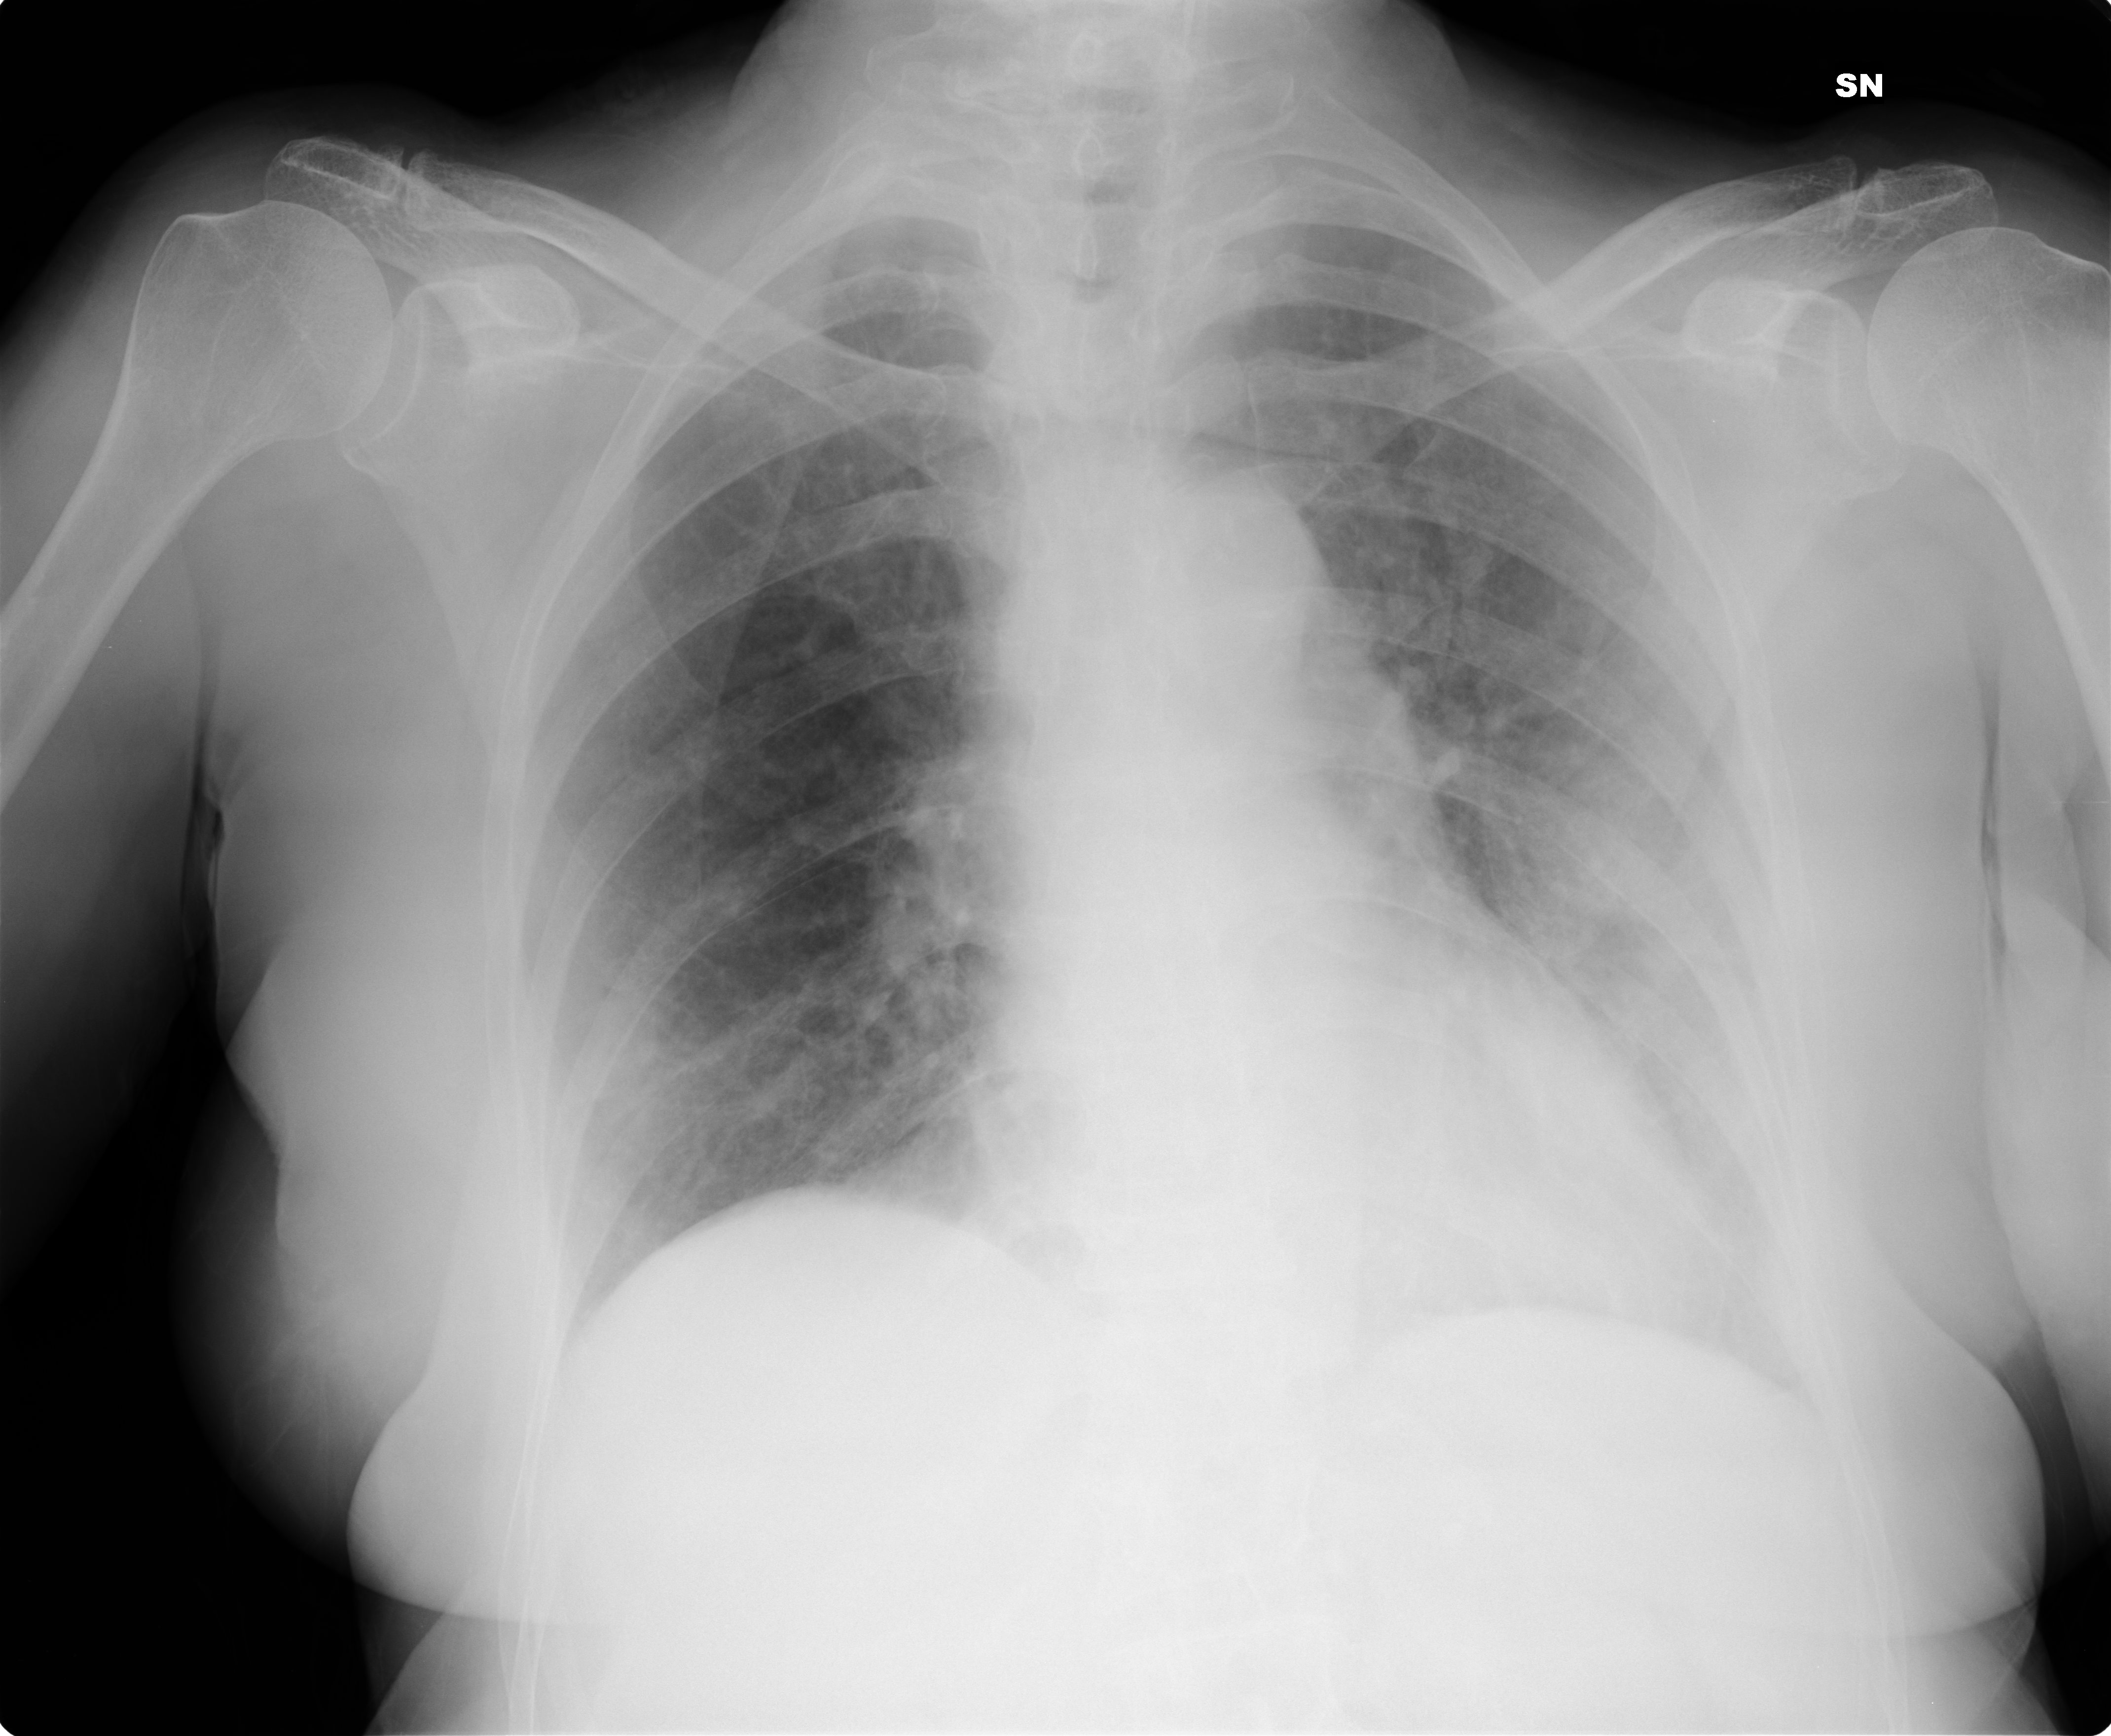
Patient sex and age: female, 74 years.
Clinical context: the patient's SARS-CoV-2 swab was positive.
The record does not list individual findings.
Chest X-ray (CXR).
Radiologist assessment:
Abnormal (finding recorded).